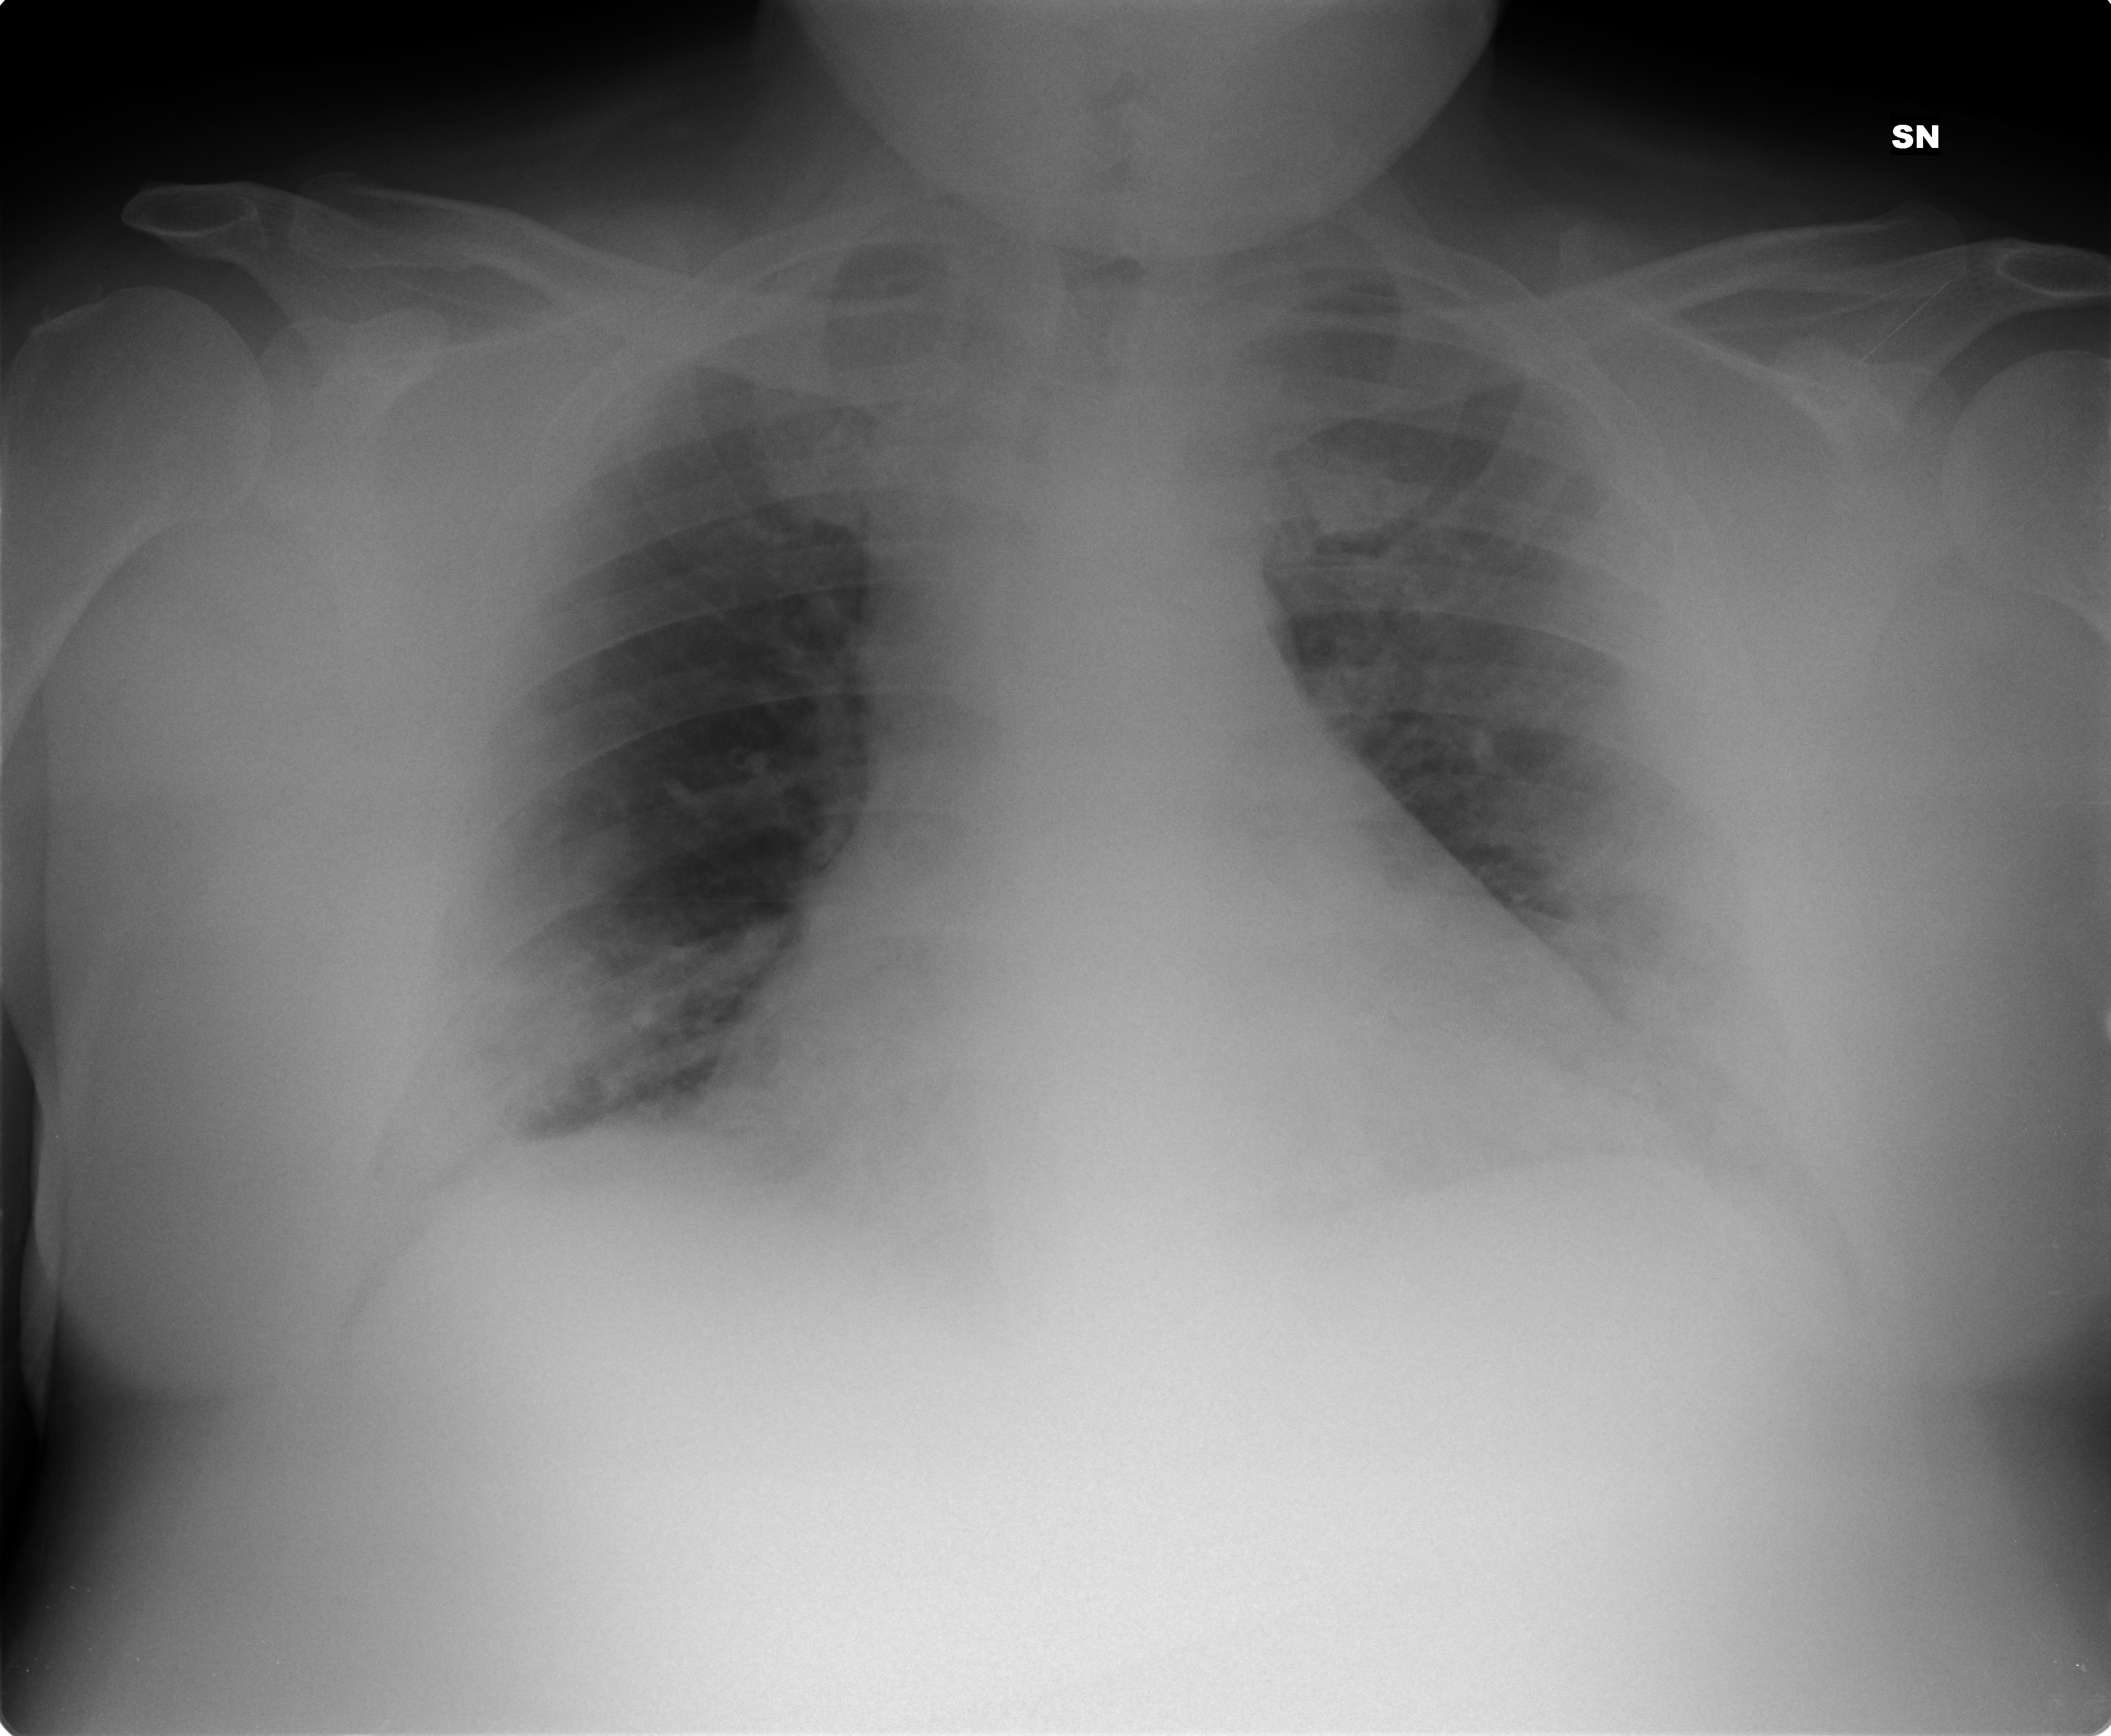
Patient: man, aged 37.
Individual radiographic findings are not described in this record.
Radiograph of the thorax.
The patient tested positive for COVID-19 on a nasopharyngeal swab.
Radiologists classed the examination as showing a radiological finding.